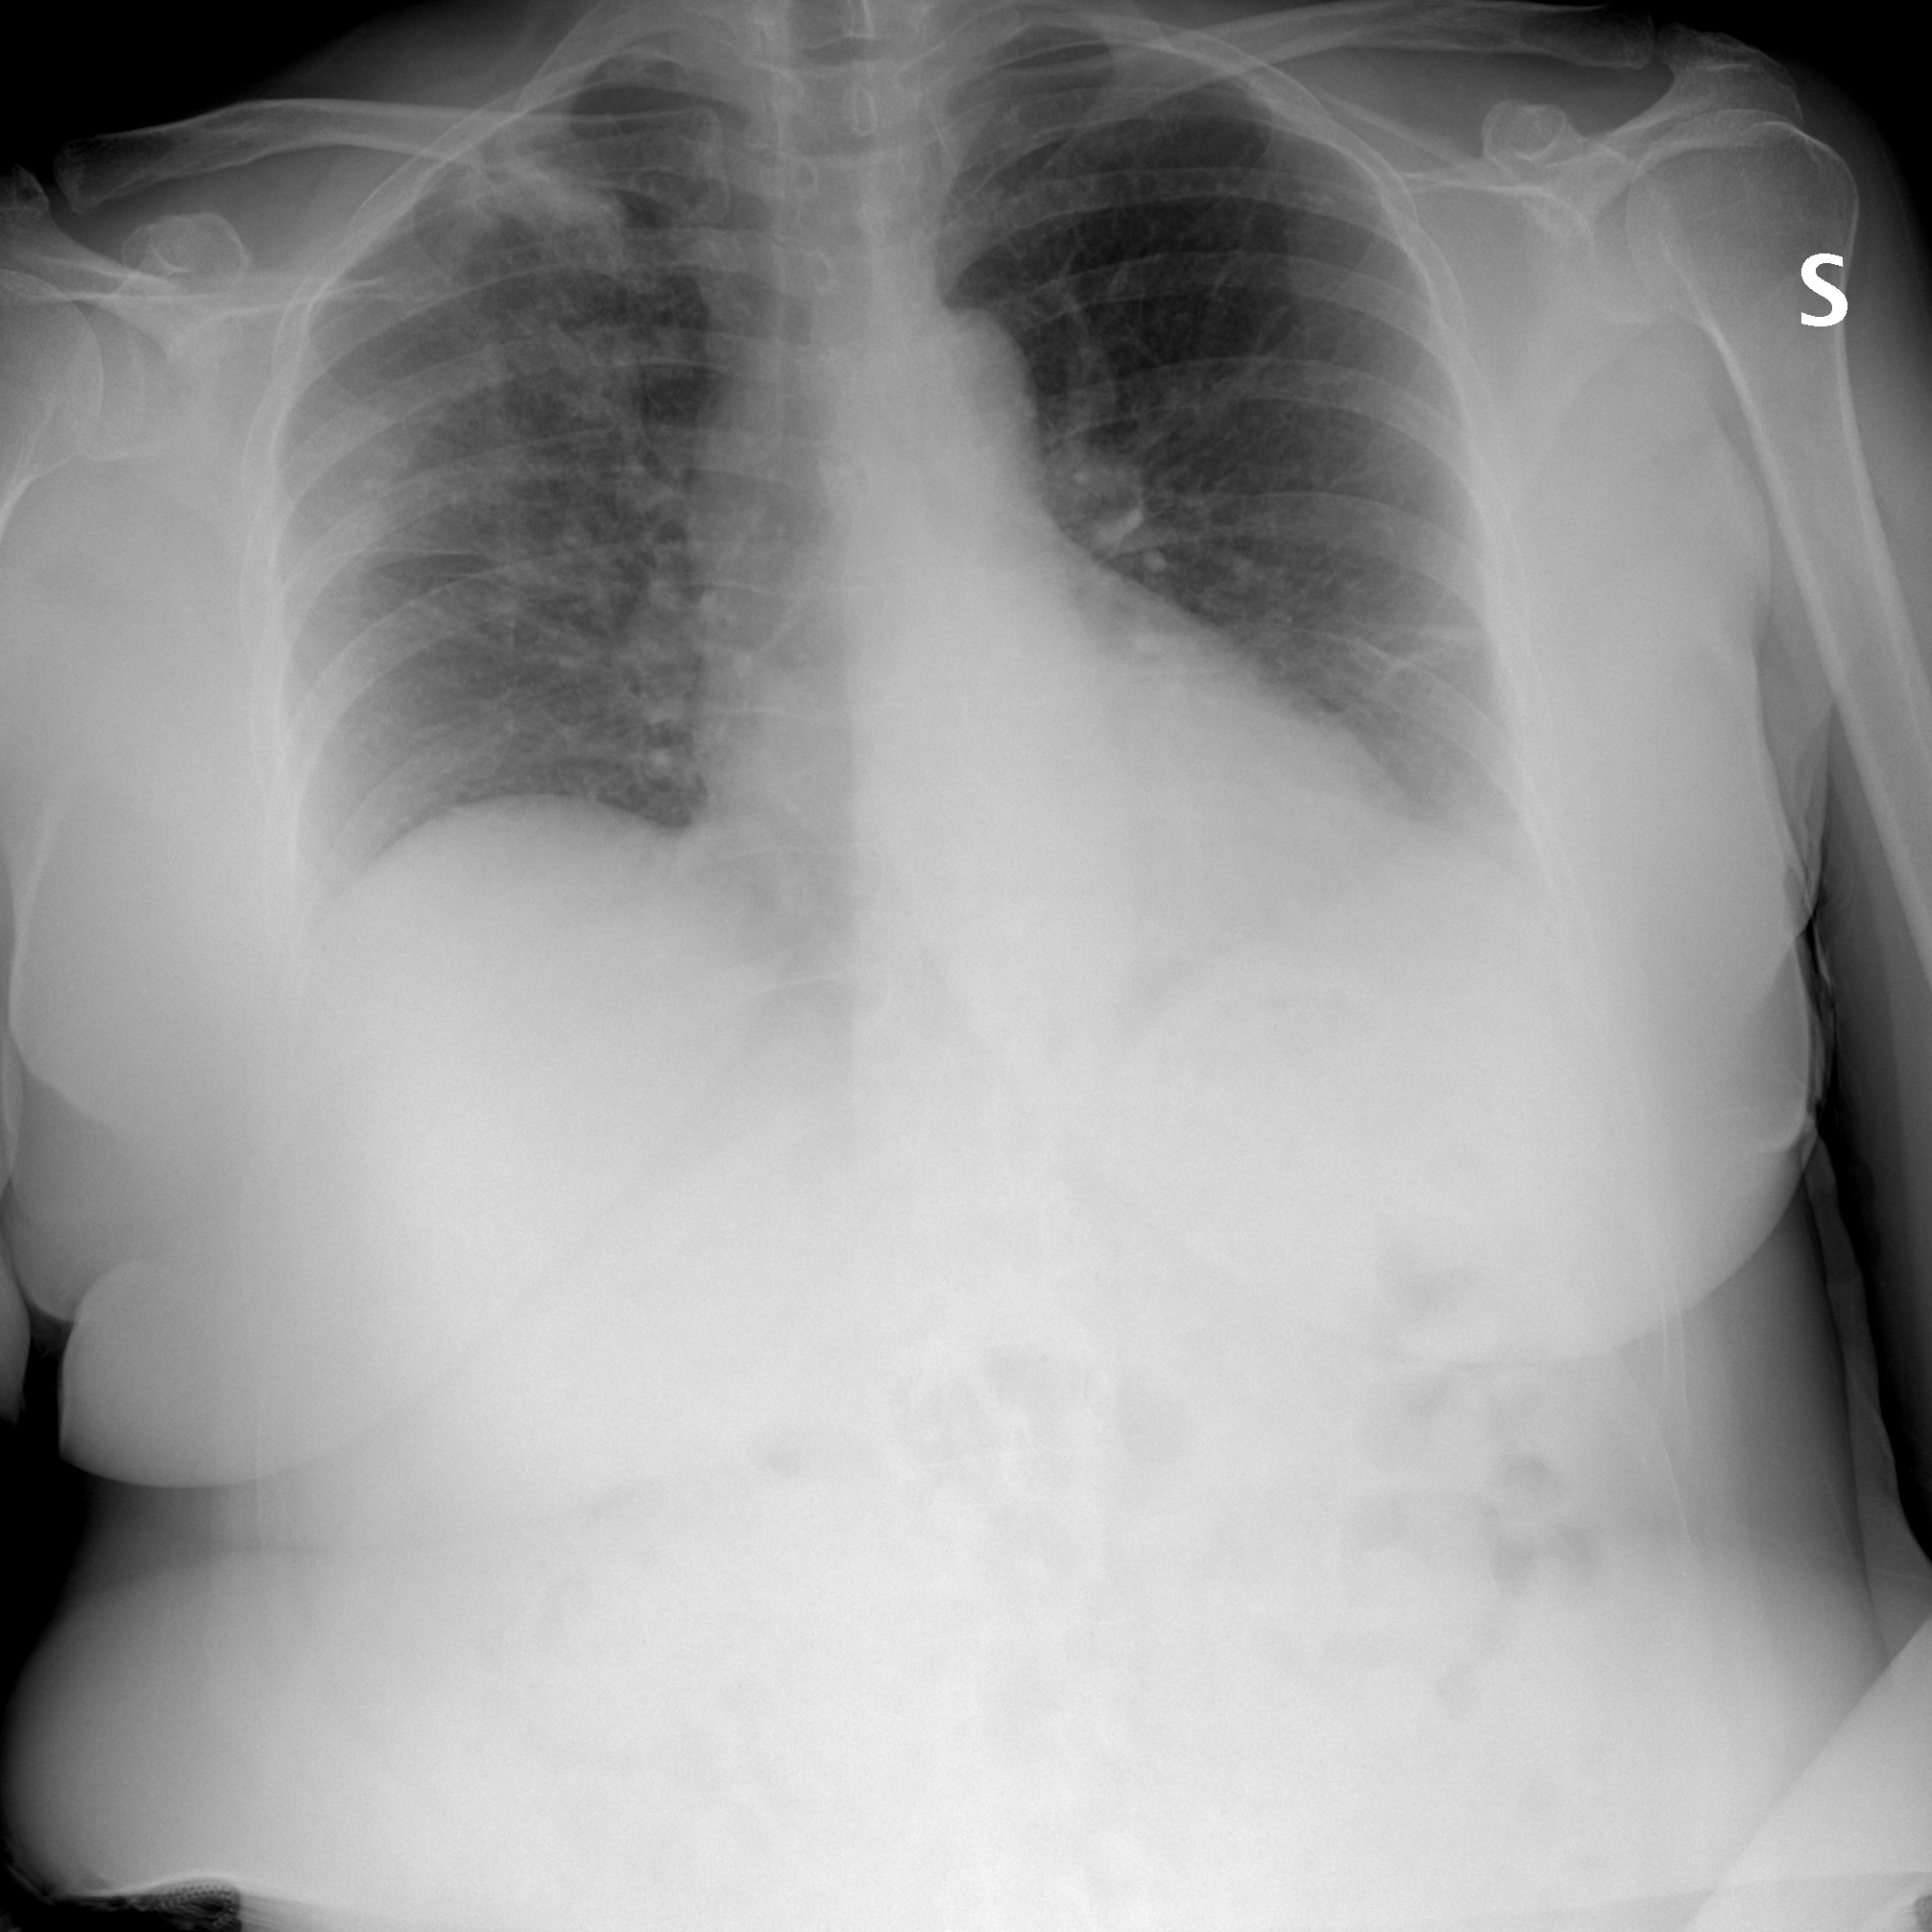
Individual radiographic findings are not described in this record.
Radiograph of the thorax, anteroposterior (AP) projection.
LABORATORY (SARS-CoV-2, nasopharyngeal swab):
Positive (virus detected).